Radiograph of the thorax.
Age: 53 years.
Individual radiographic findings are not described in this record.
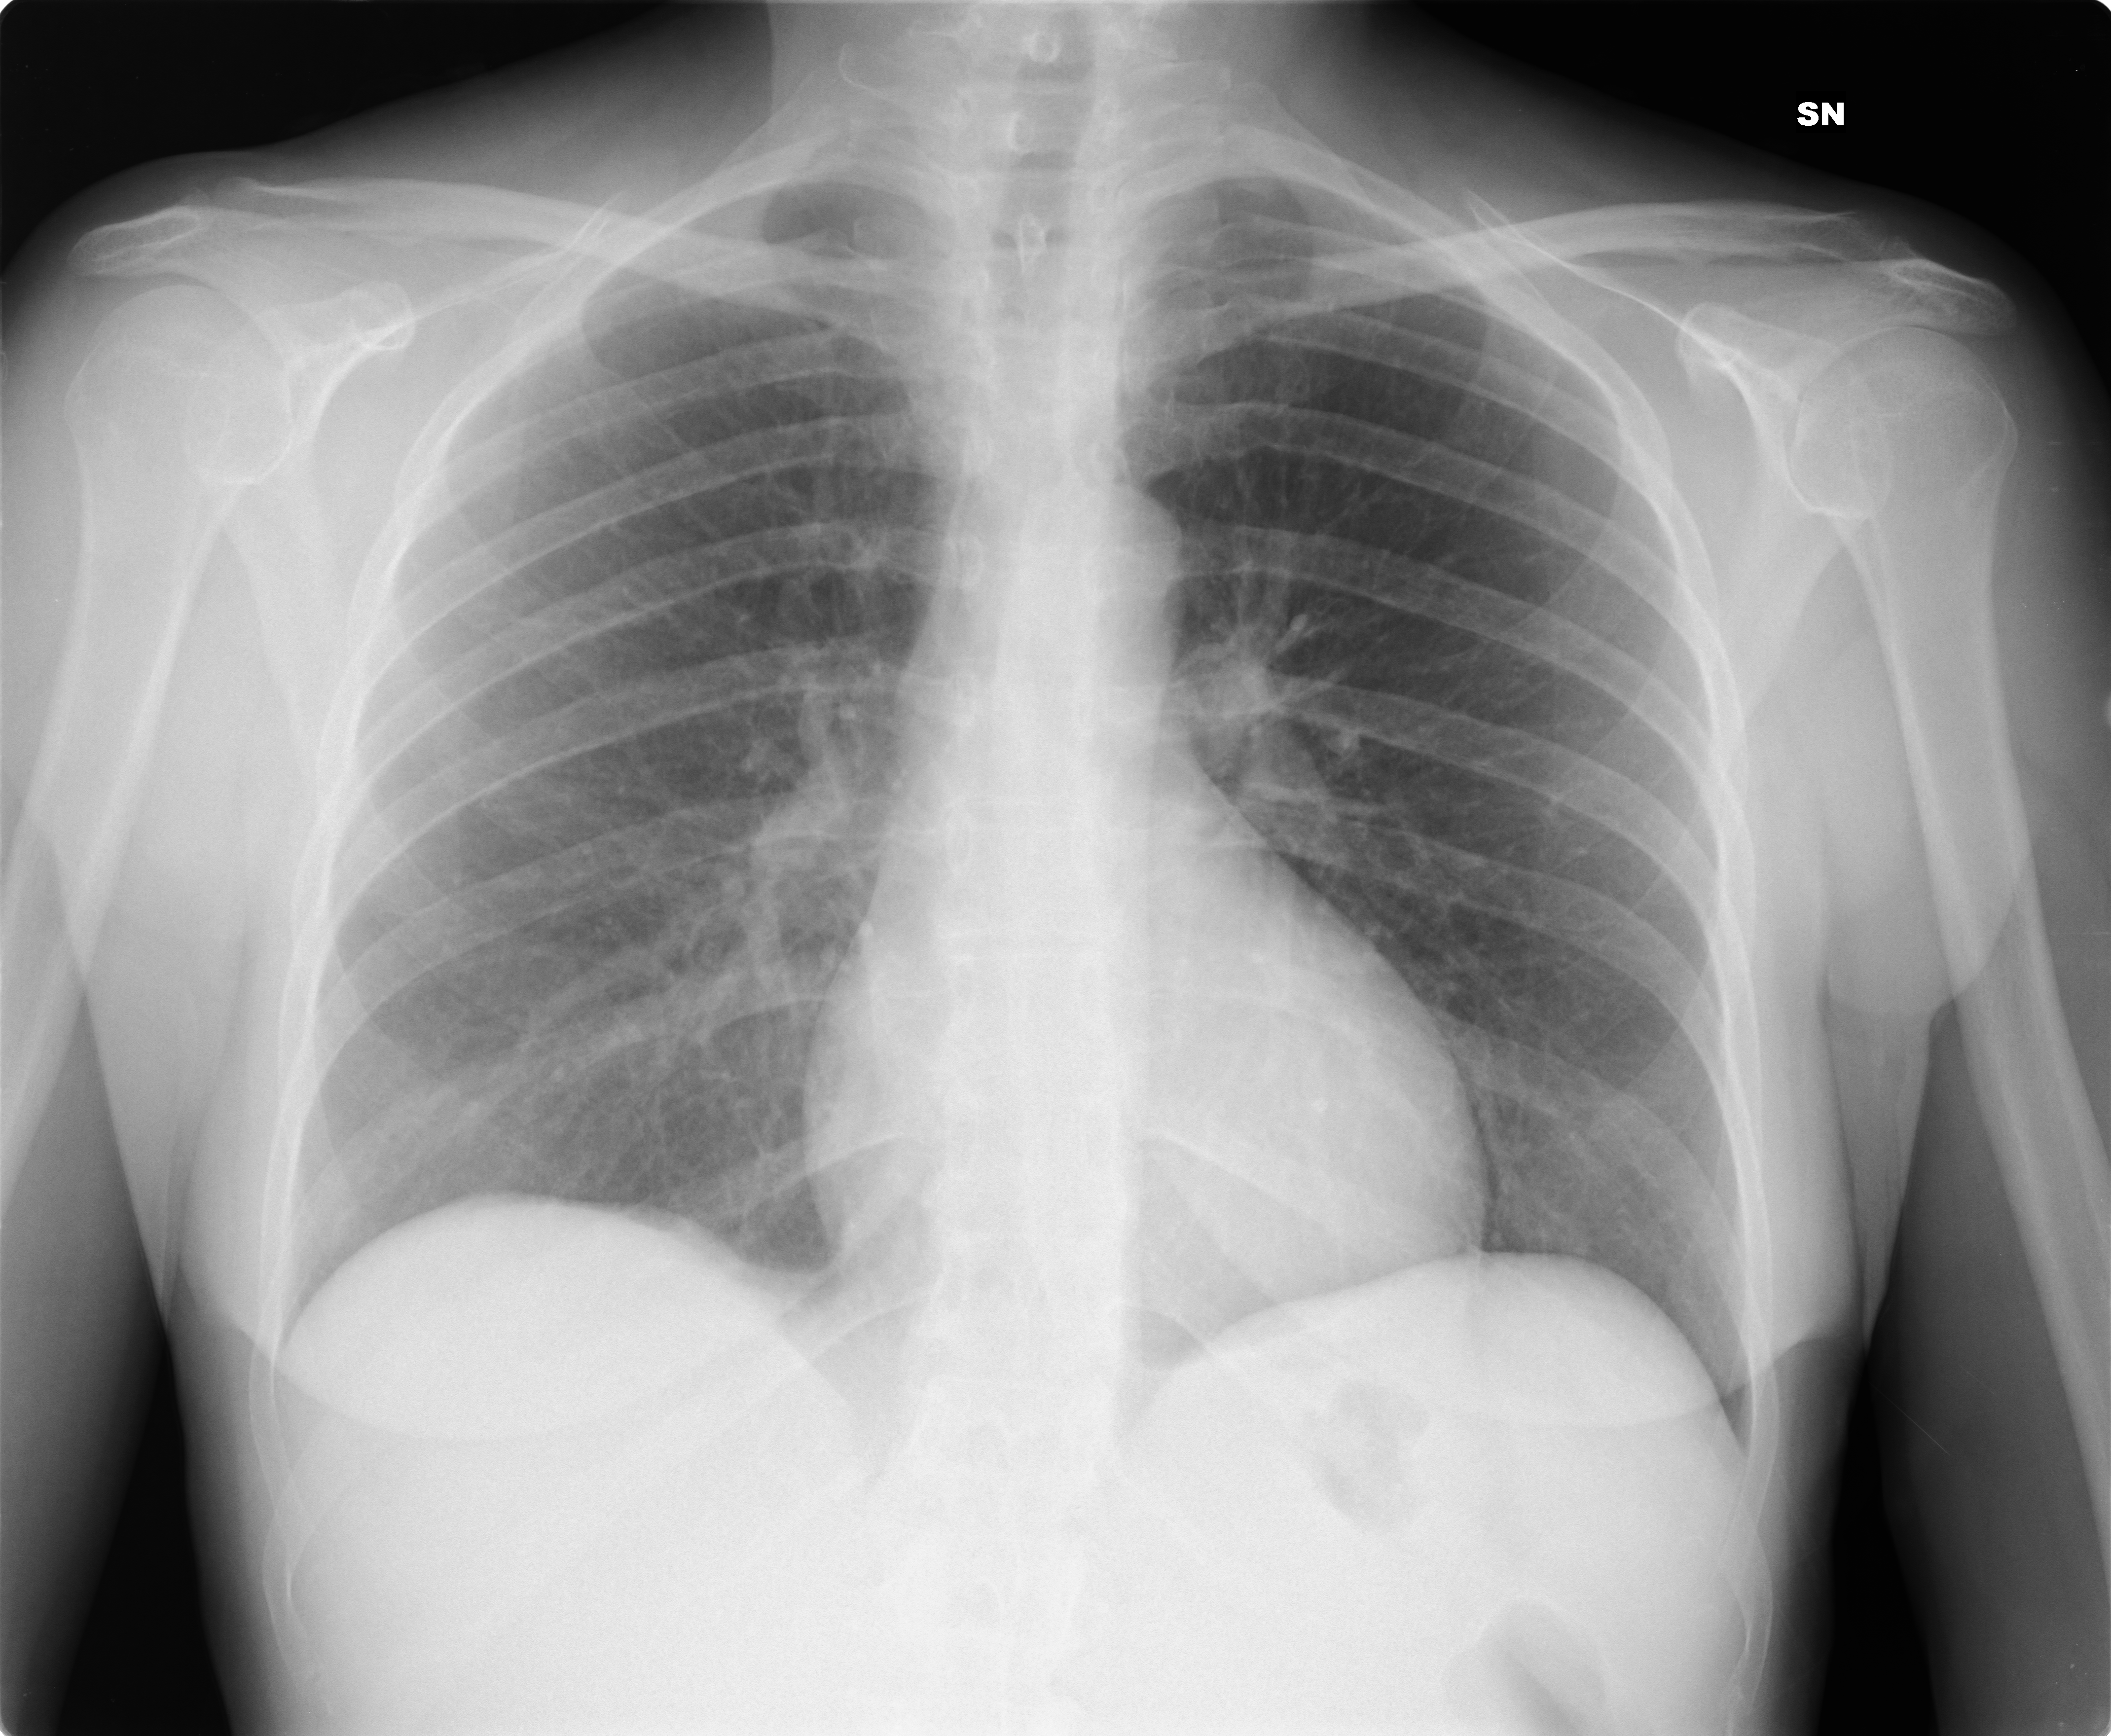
Sex: female
COVID-19 swab: positive (virus detected)
Radiologist review: no apparent lung pathology